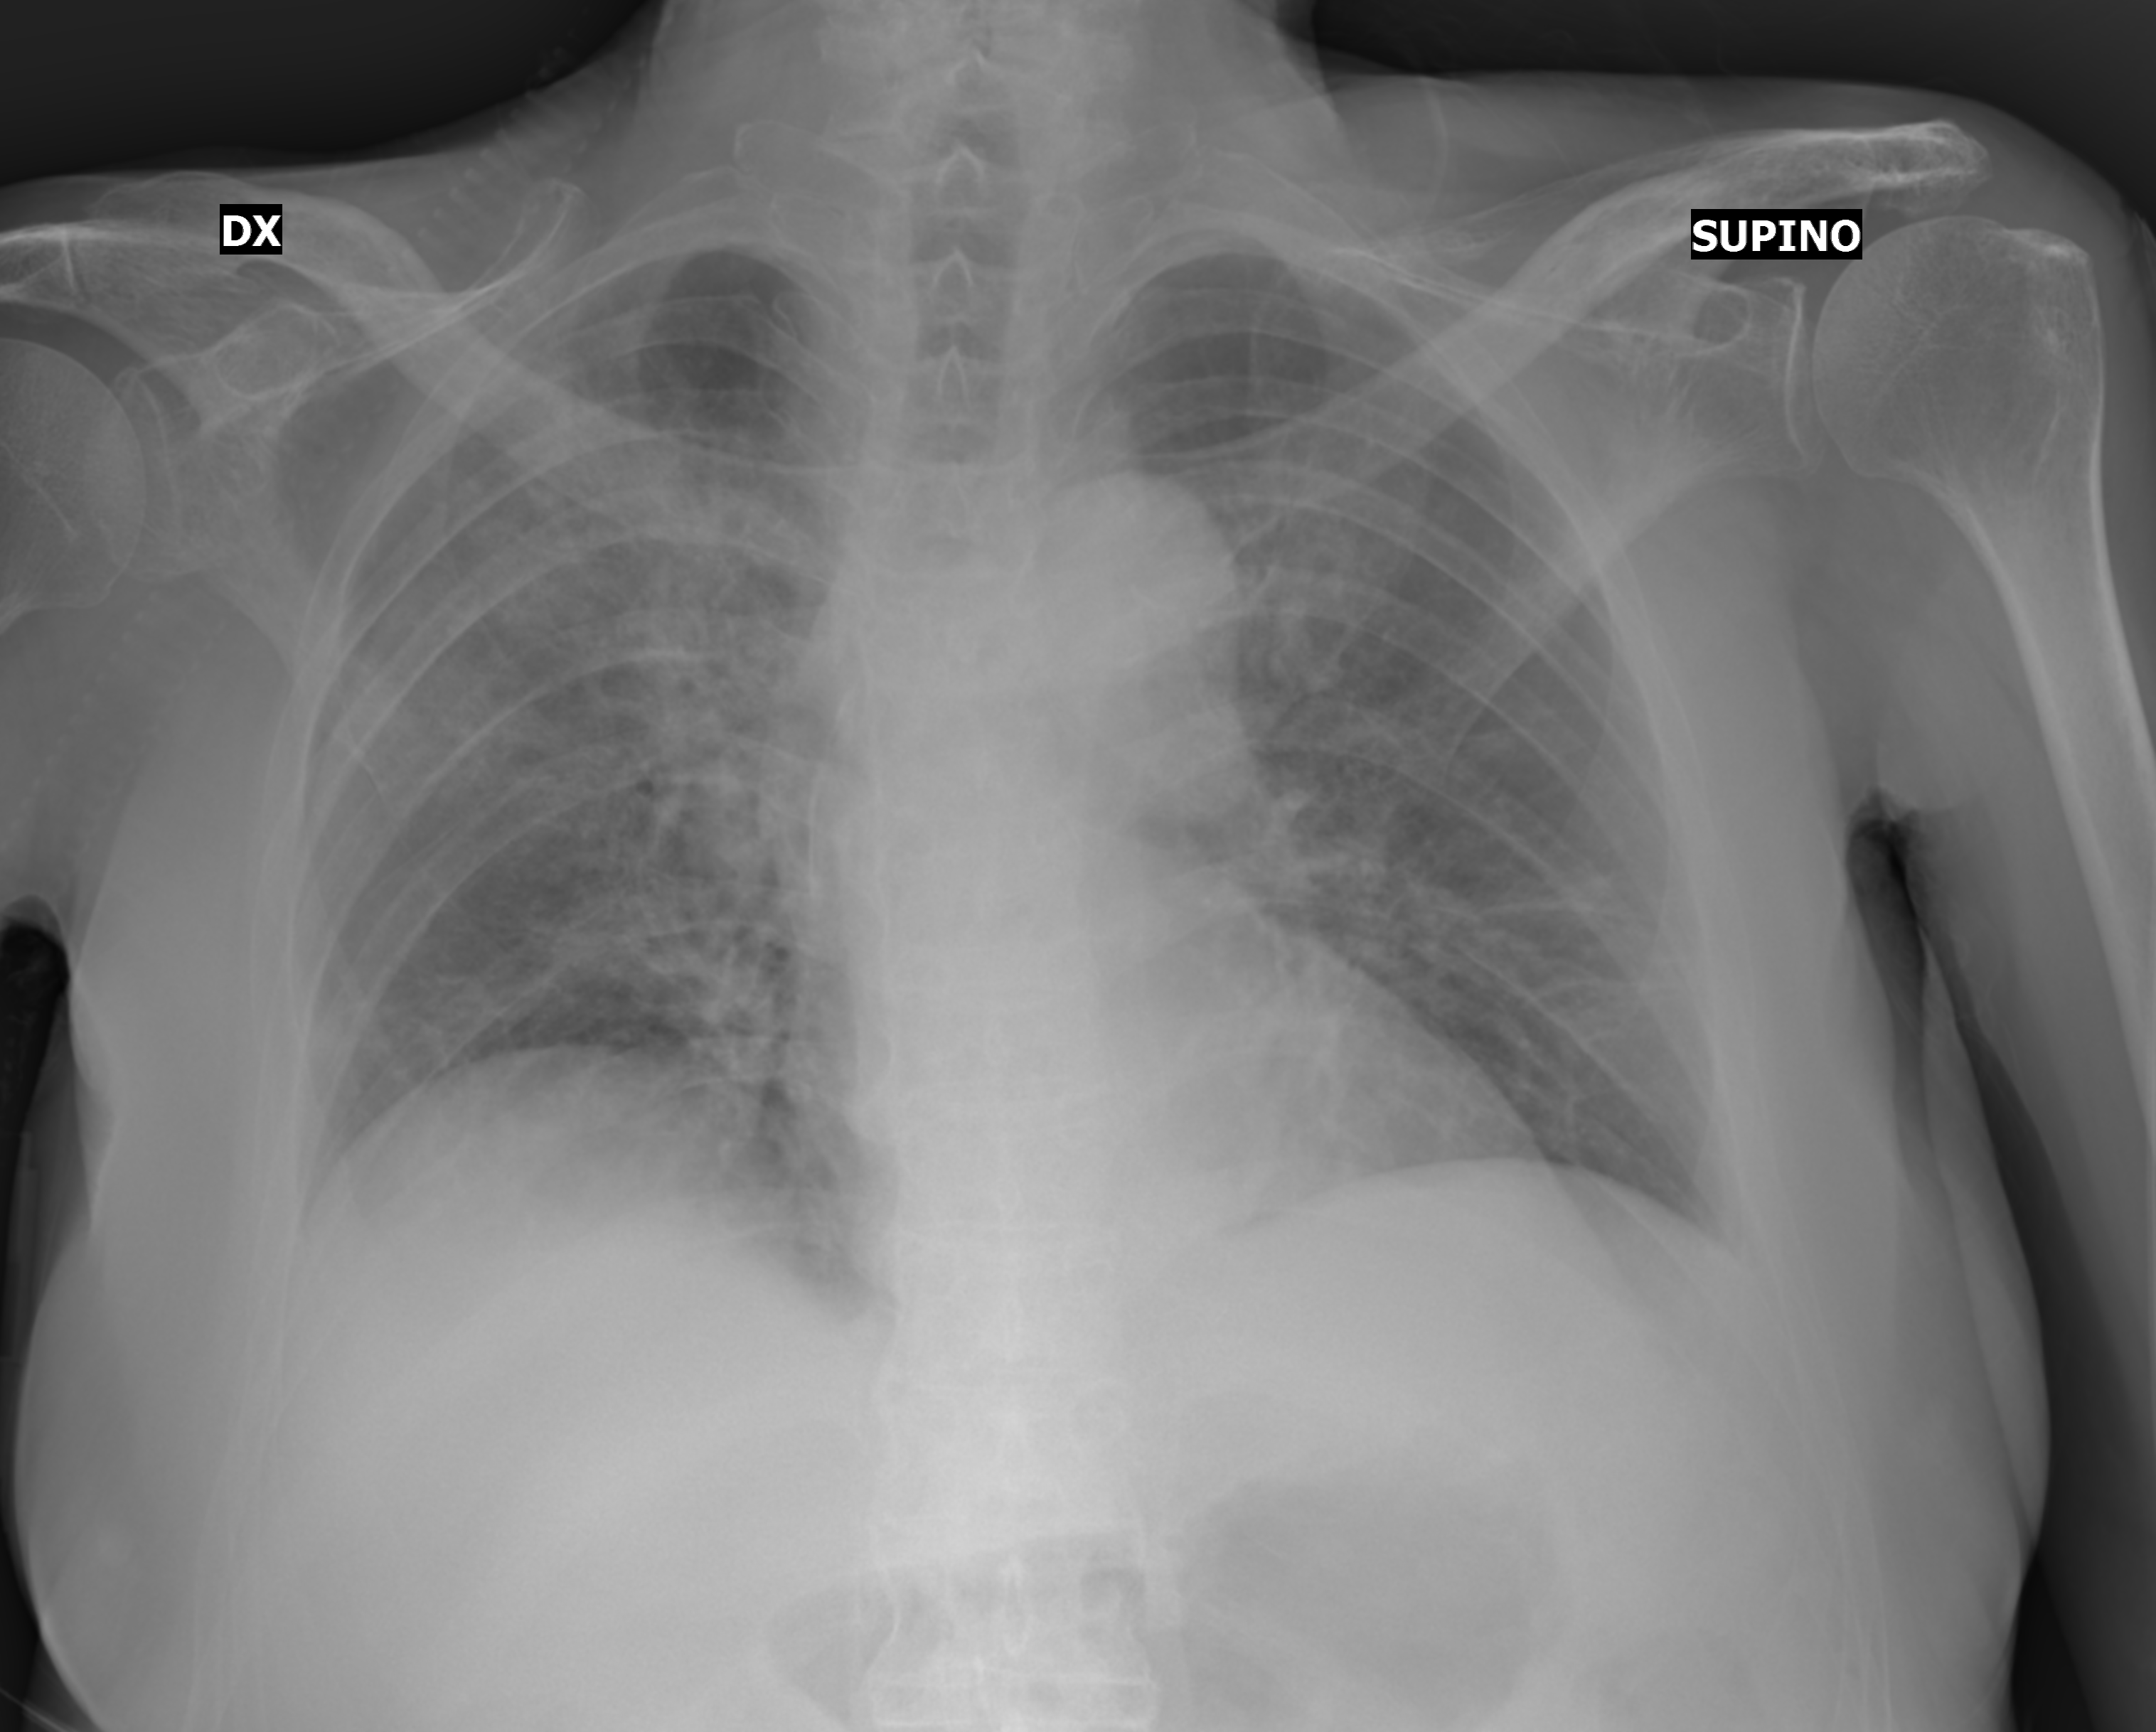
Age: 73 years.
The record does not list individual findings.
{"study": "chest radiograph", "view": "AP (anteroposterior)", "patient_sex": "male", "sars_cov_2_swab": "positive (virus detected)"}